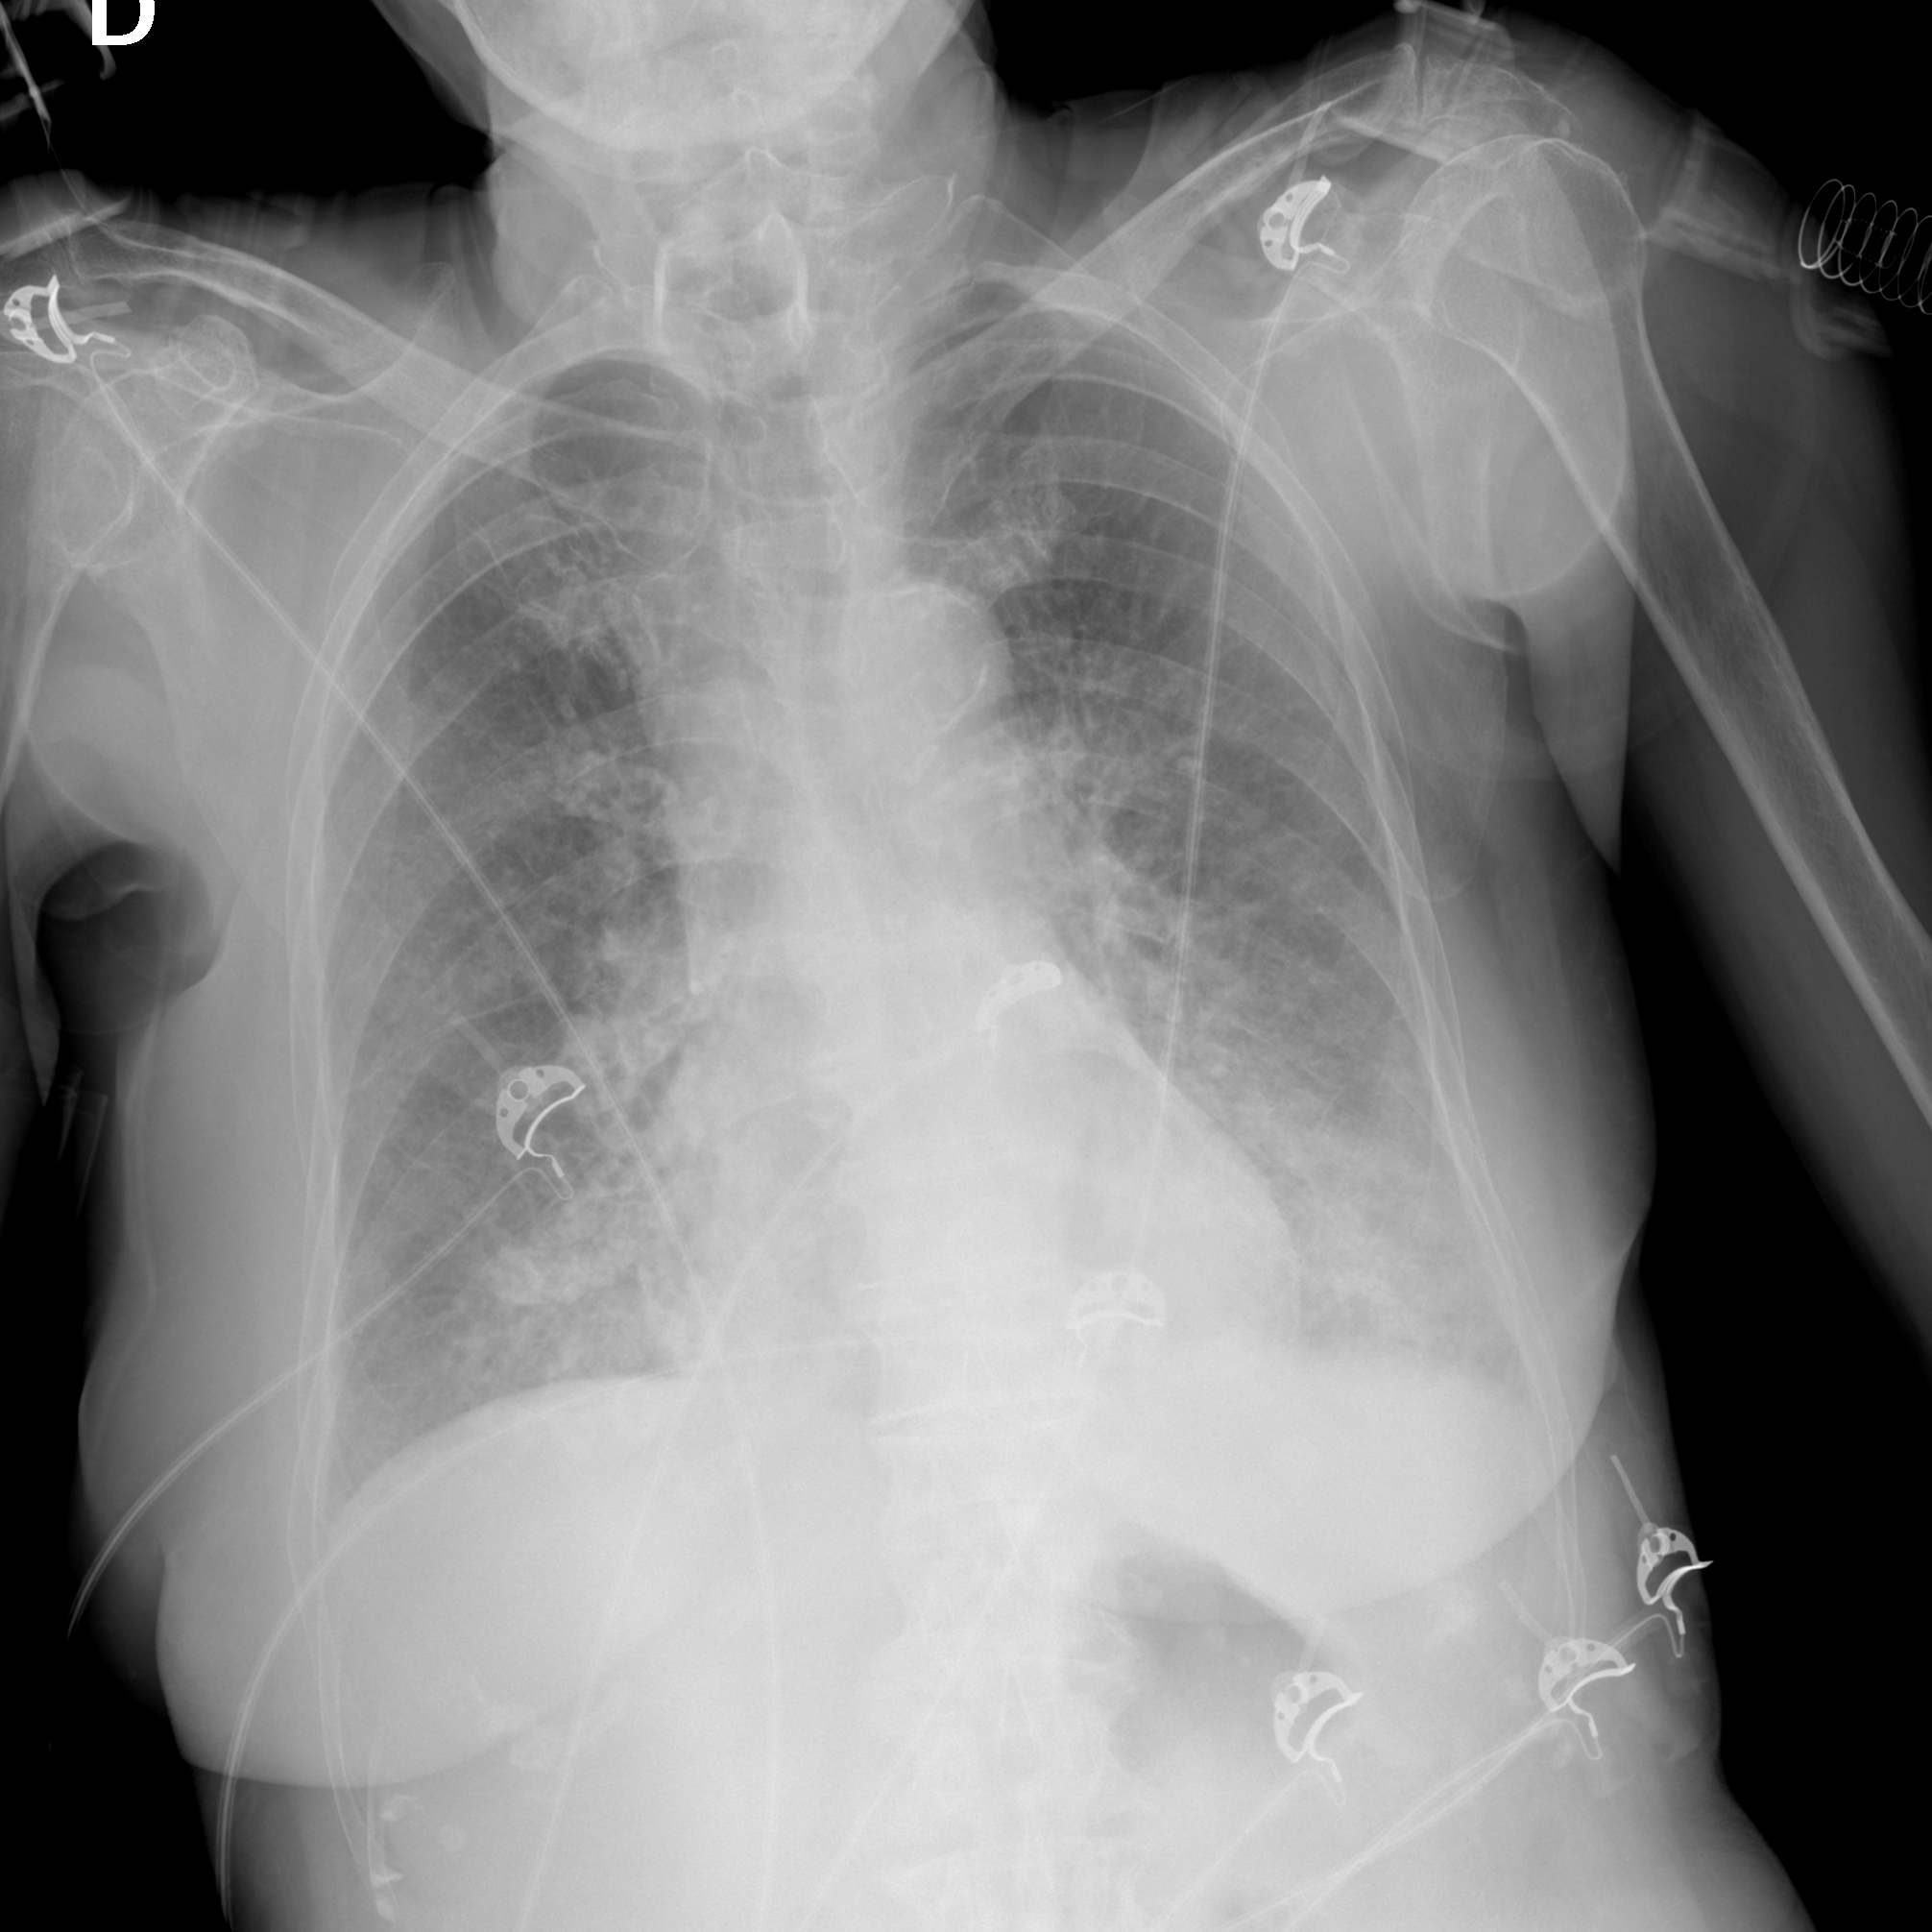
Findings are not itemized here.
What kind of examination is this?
Radiograph of the thorax, AP projection.
The patient tested positive for COVID-19 on a nasopharyngeal swab.